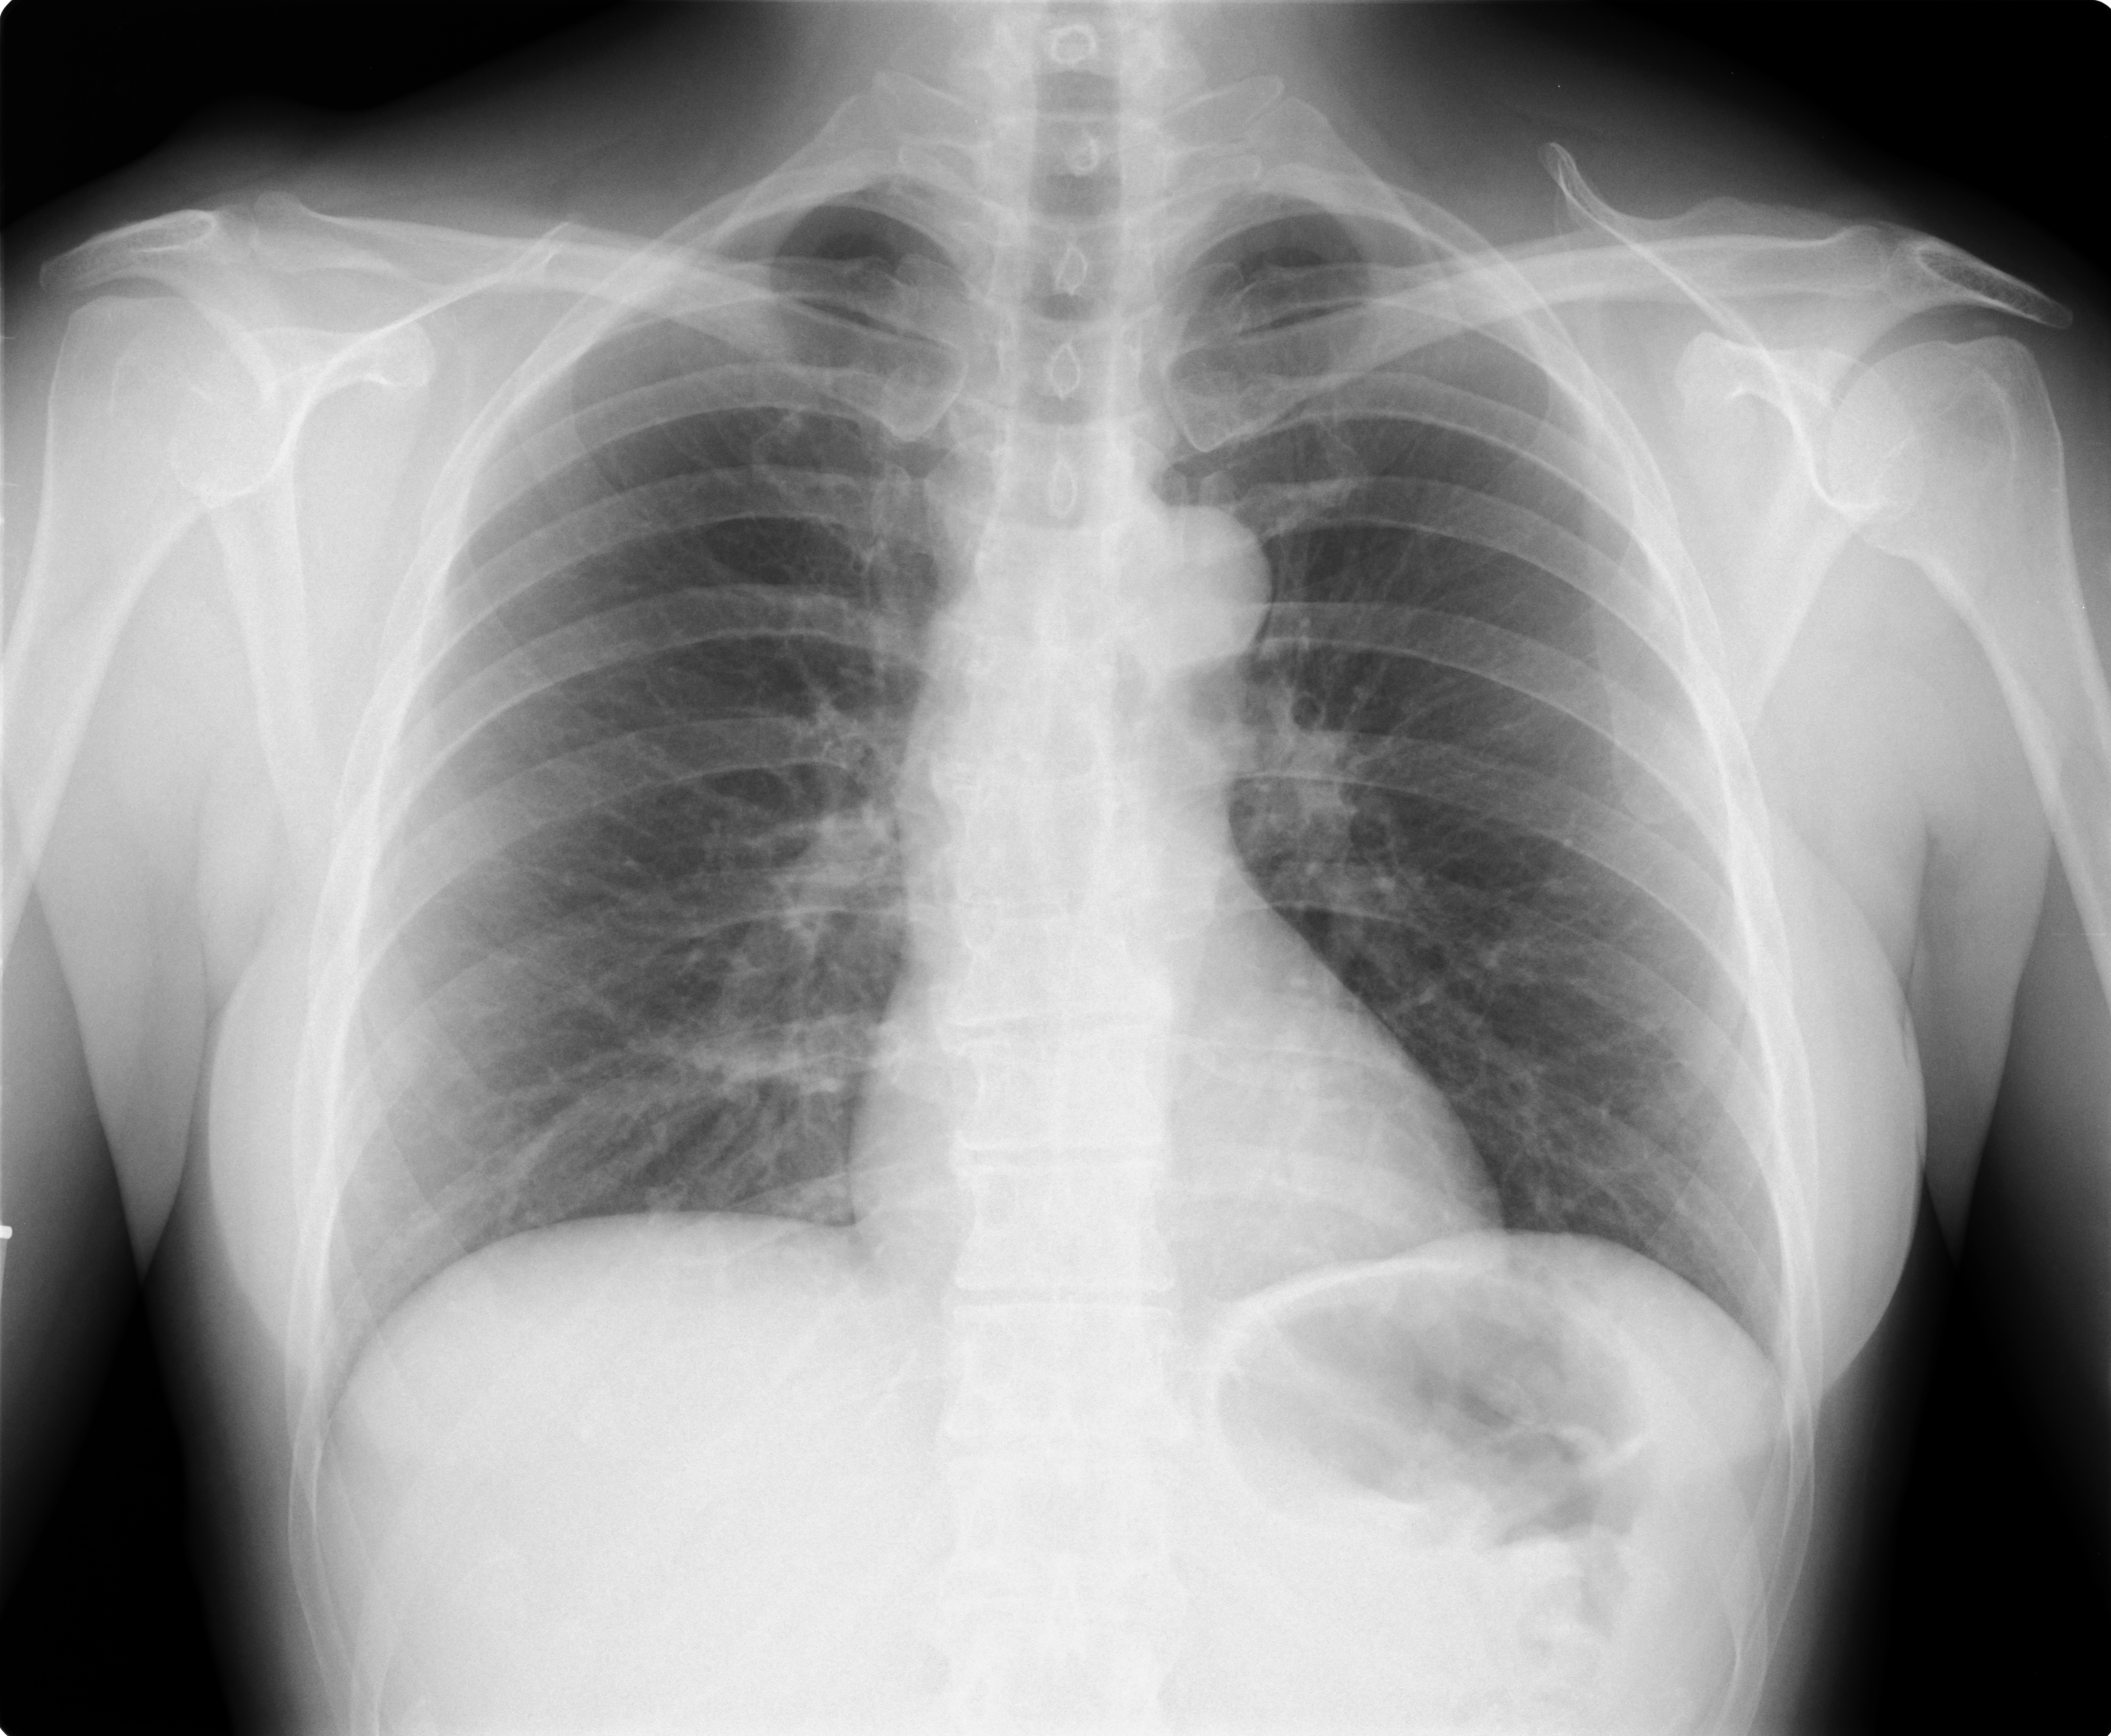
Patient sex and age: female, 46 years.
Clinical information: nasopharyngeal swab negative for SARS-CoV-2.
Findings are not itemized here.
Radiograph of the thorax.
Radiologists recorded no apparent lung abnormality.